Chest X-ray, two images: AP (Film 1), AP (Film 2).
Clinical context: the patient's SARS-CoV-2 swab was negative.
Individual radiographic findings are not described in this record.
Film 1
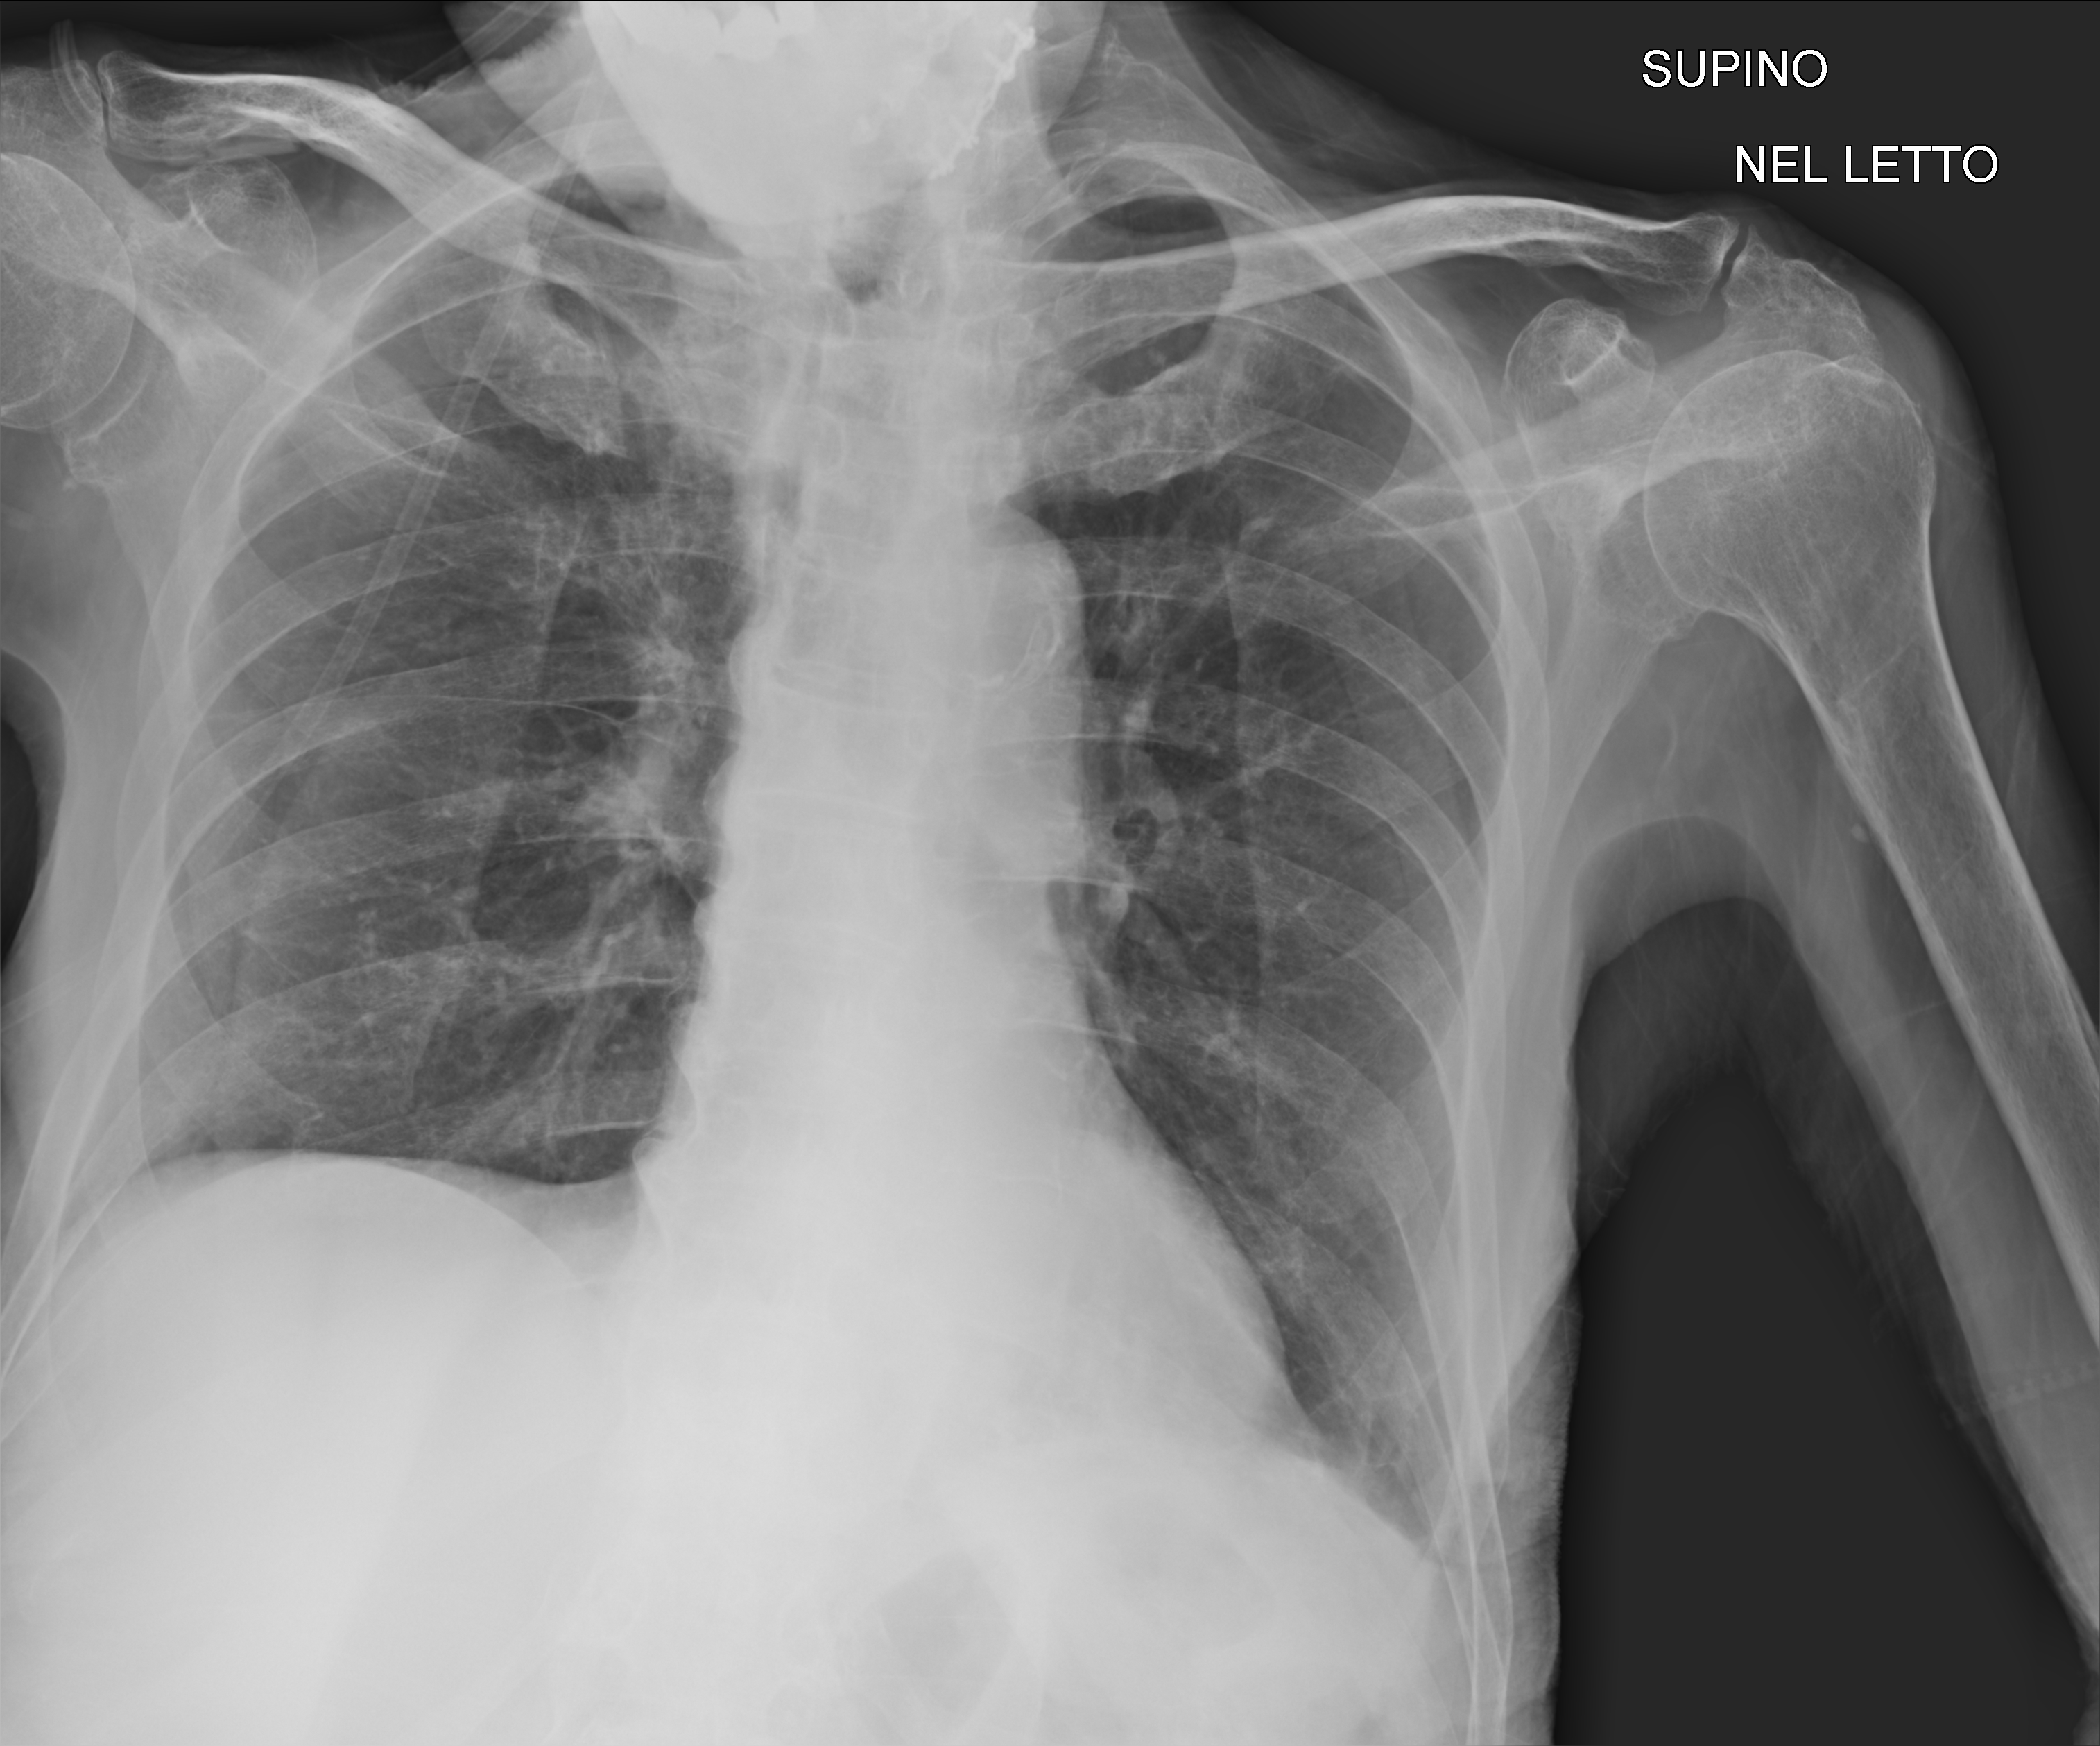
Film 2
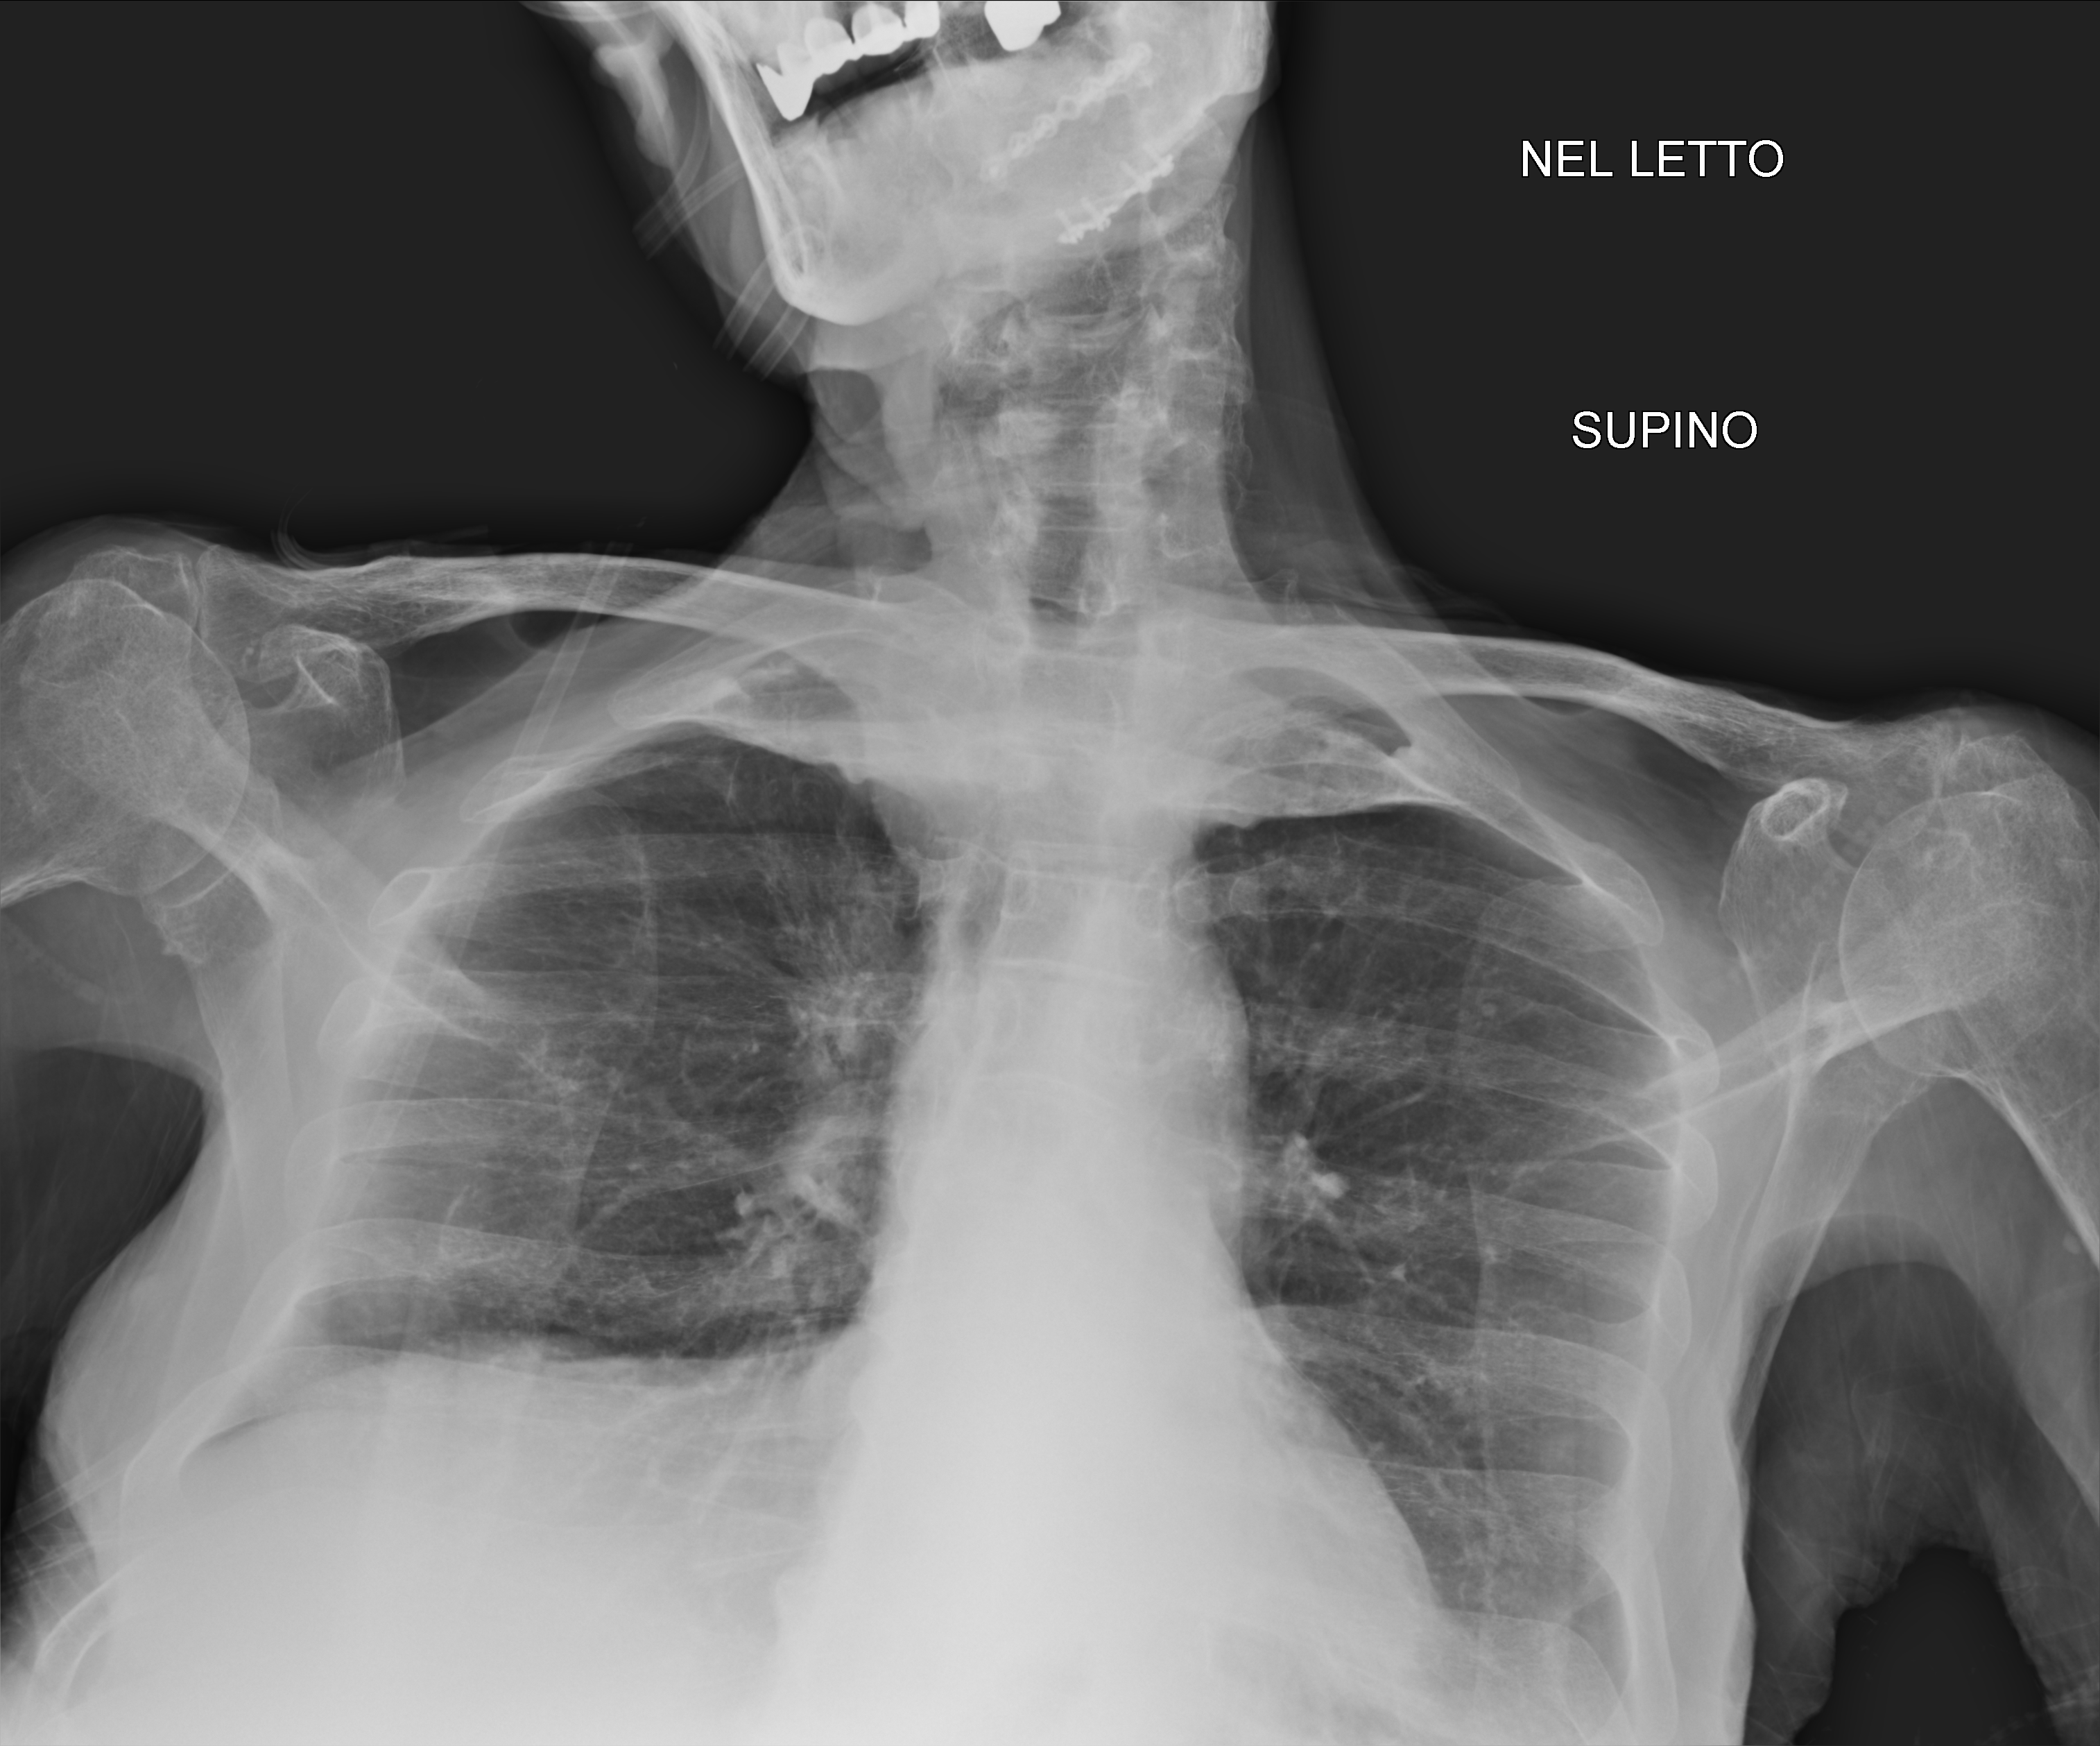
Recorded assessment: no apparent lung abnormality